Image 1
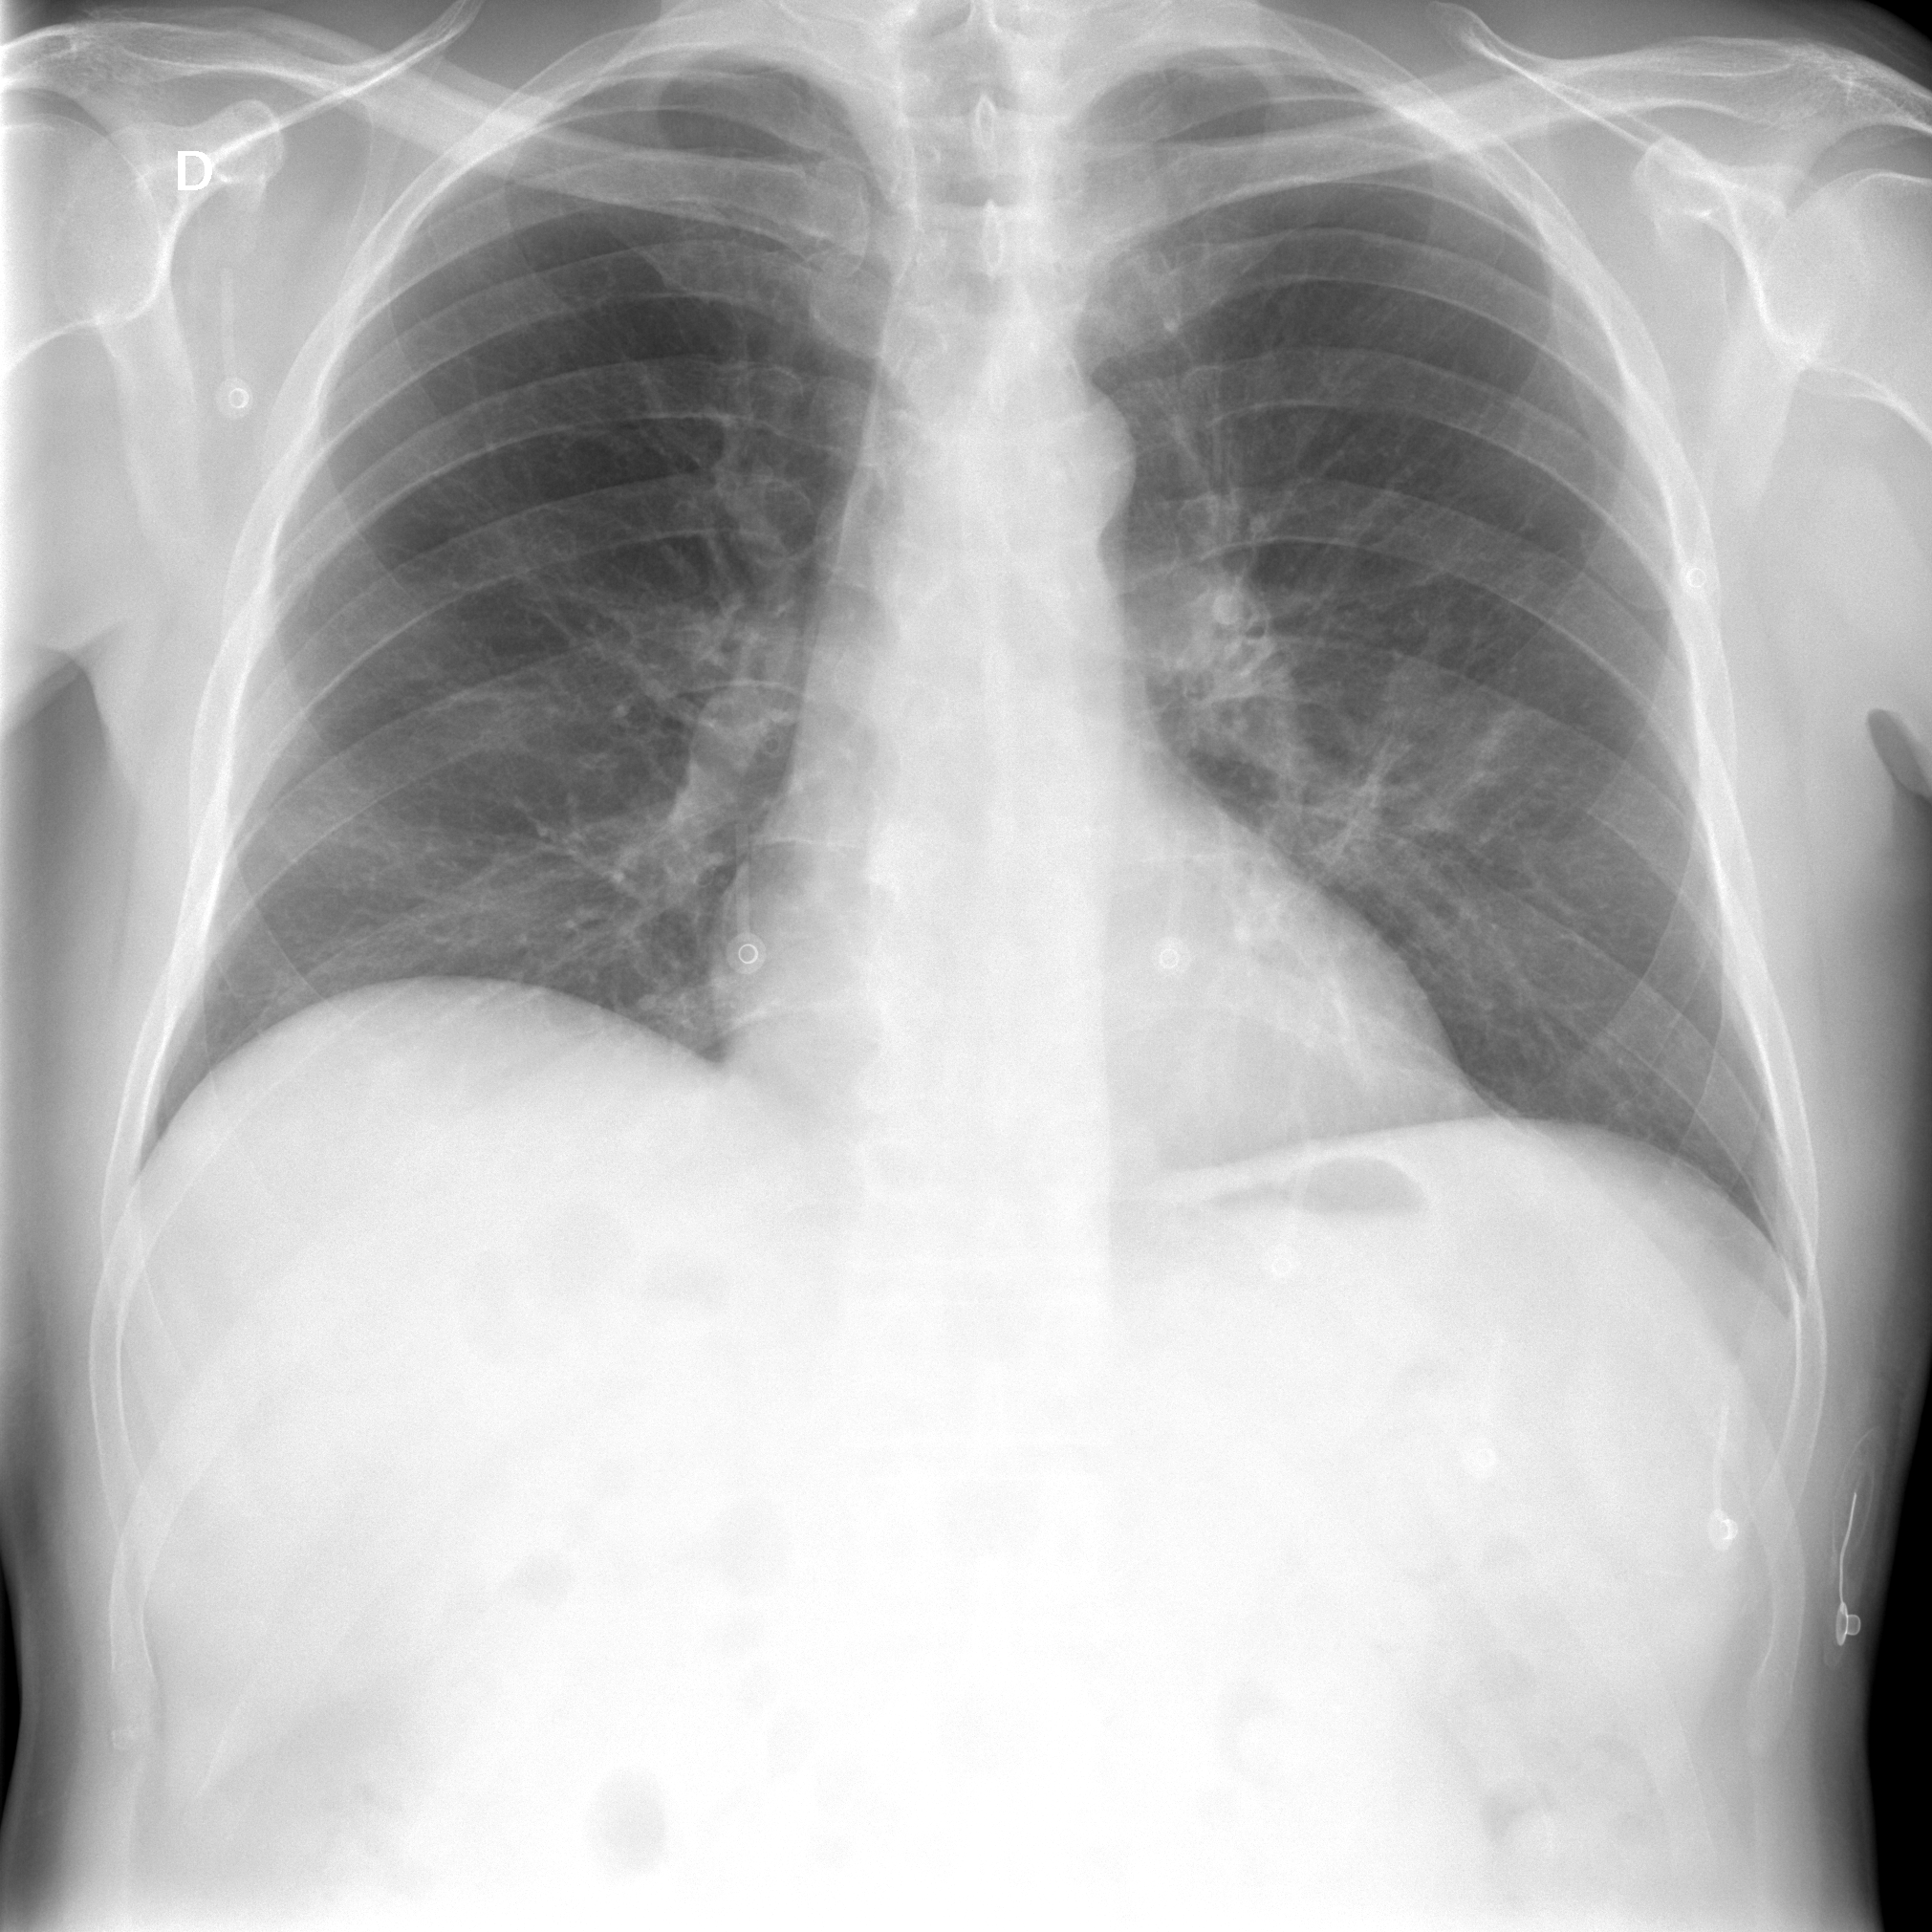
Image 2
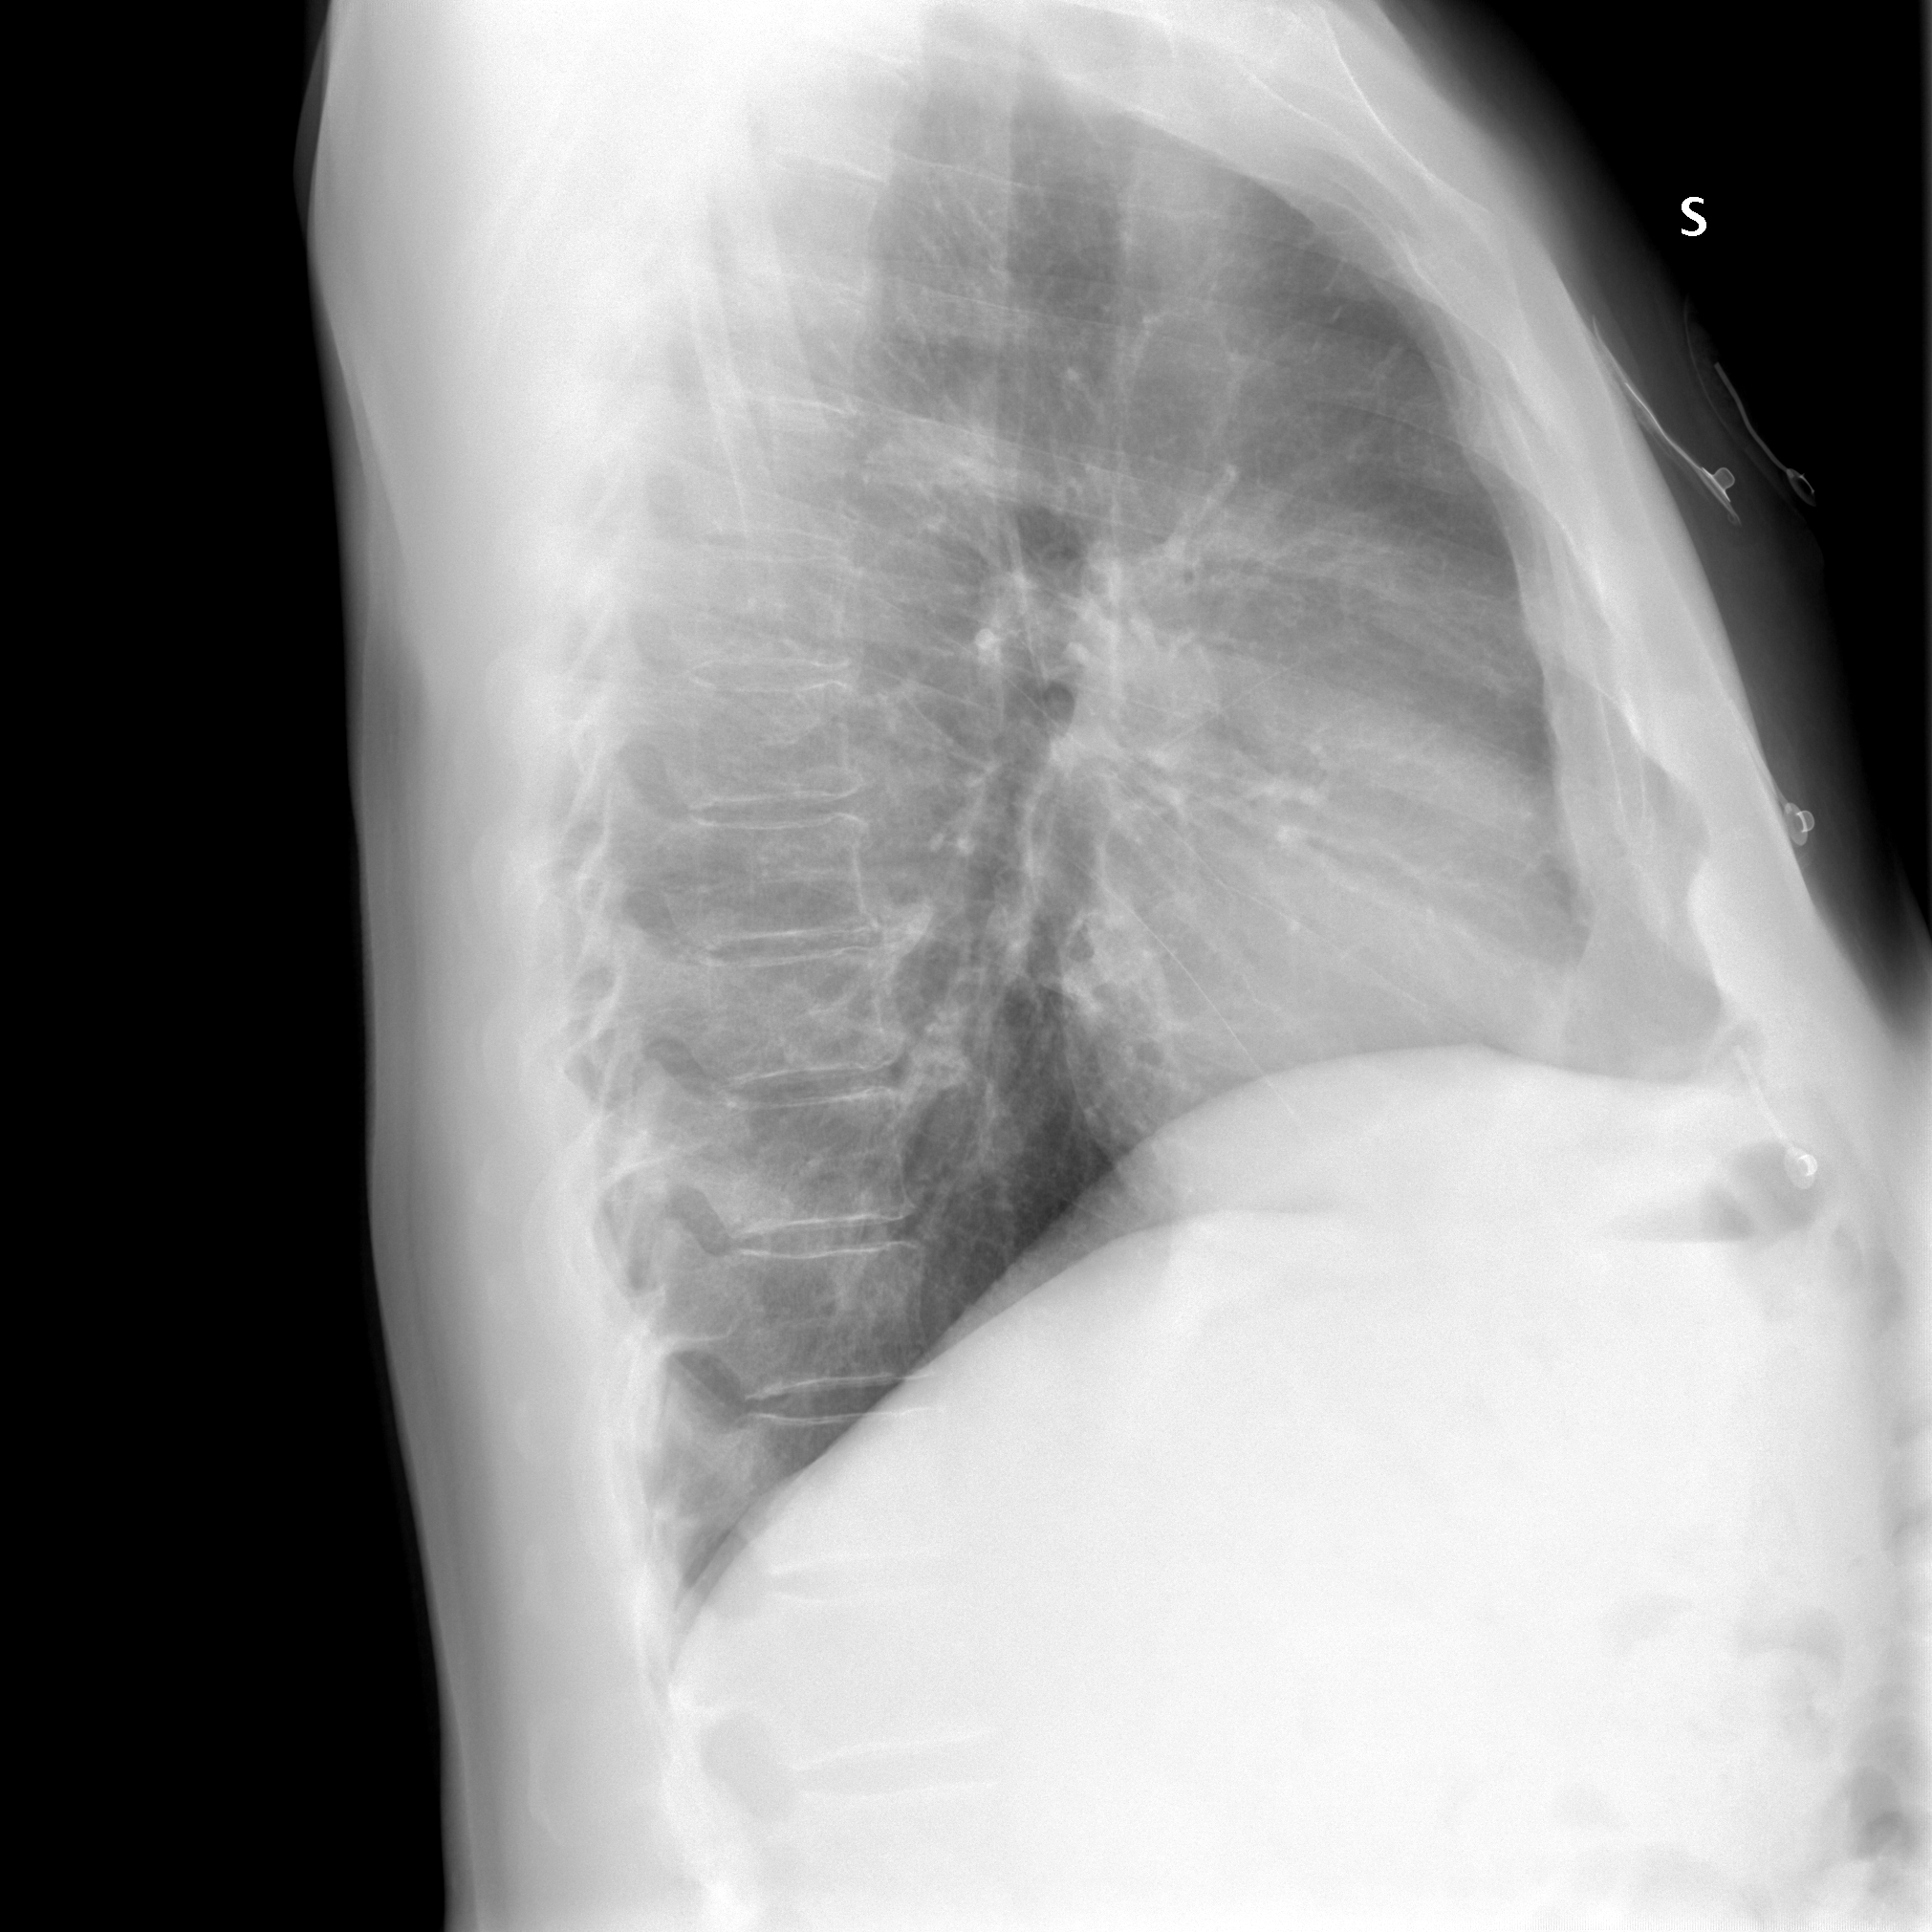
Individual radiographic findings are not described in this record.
Two chest films of the same patient: PA (Image 1), lateral (Image 2).
The patient's COVID-19 swab test came back positive.